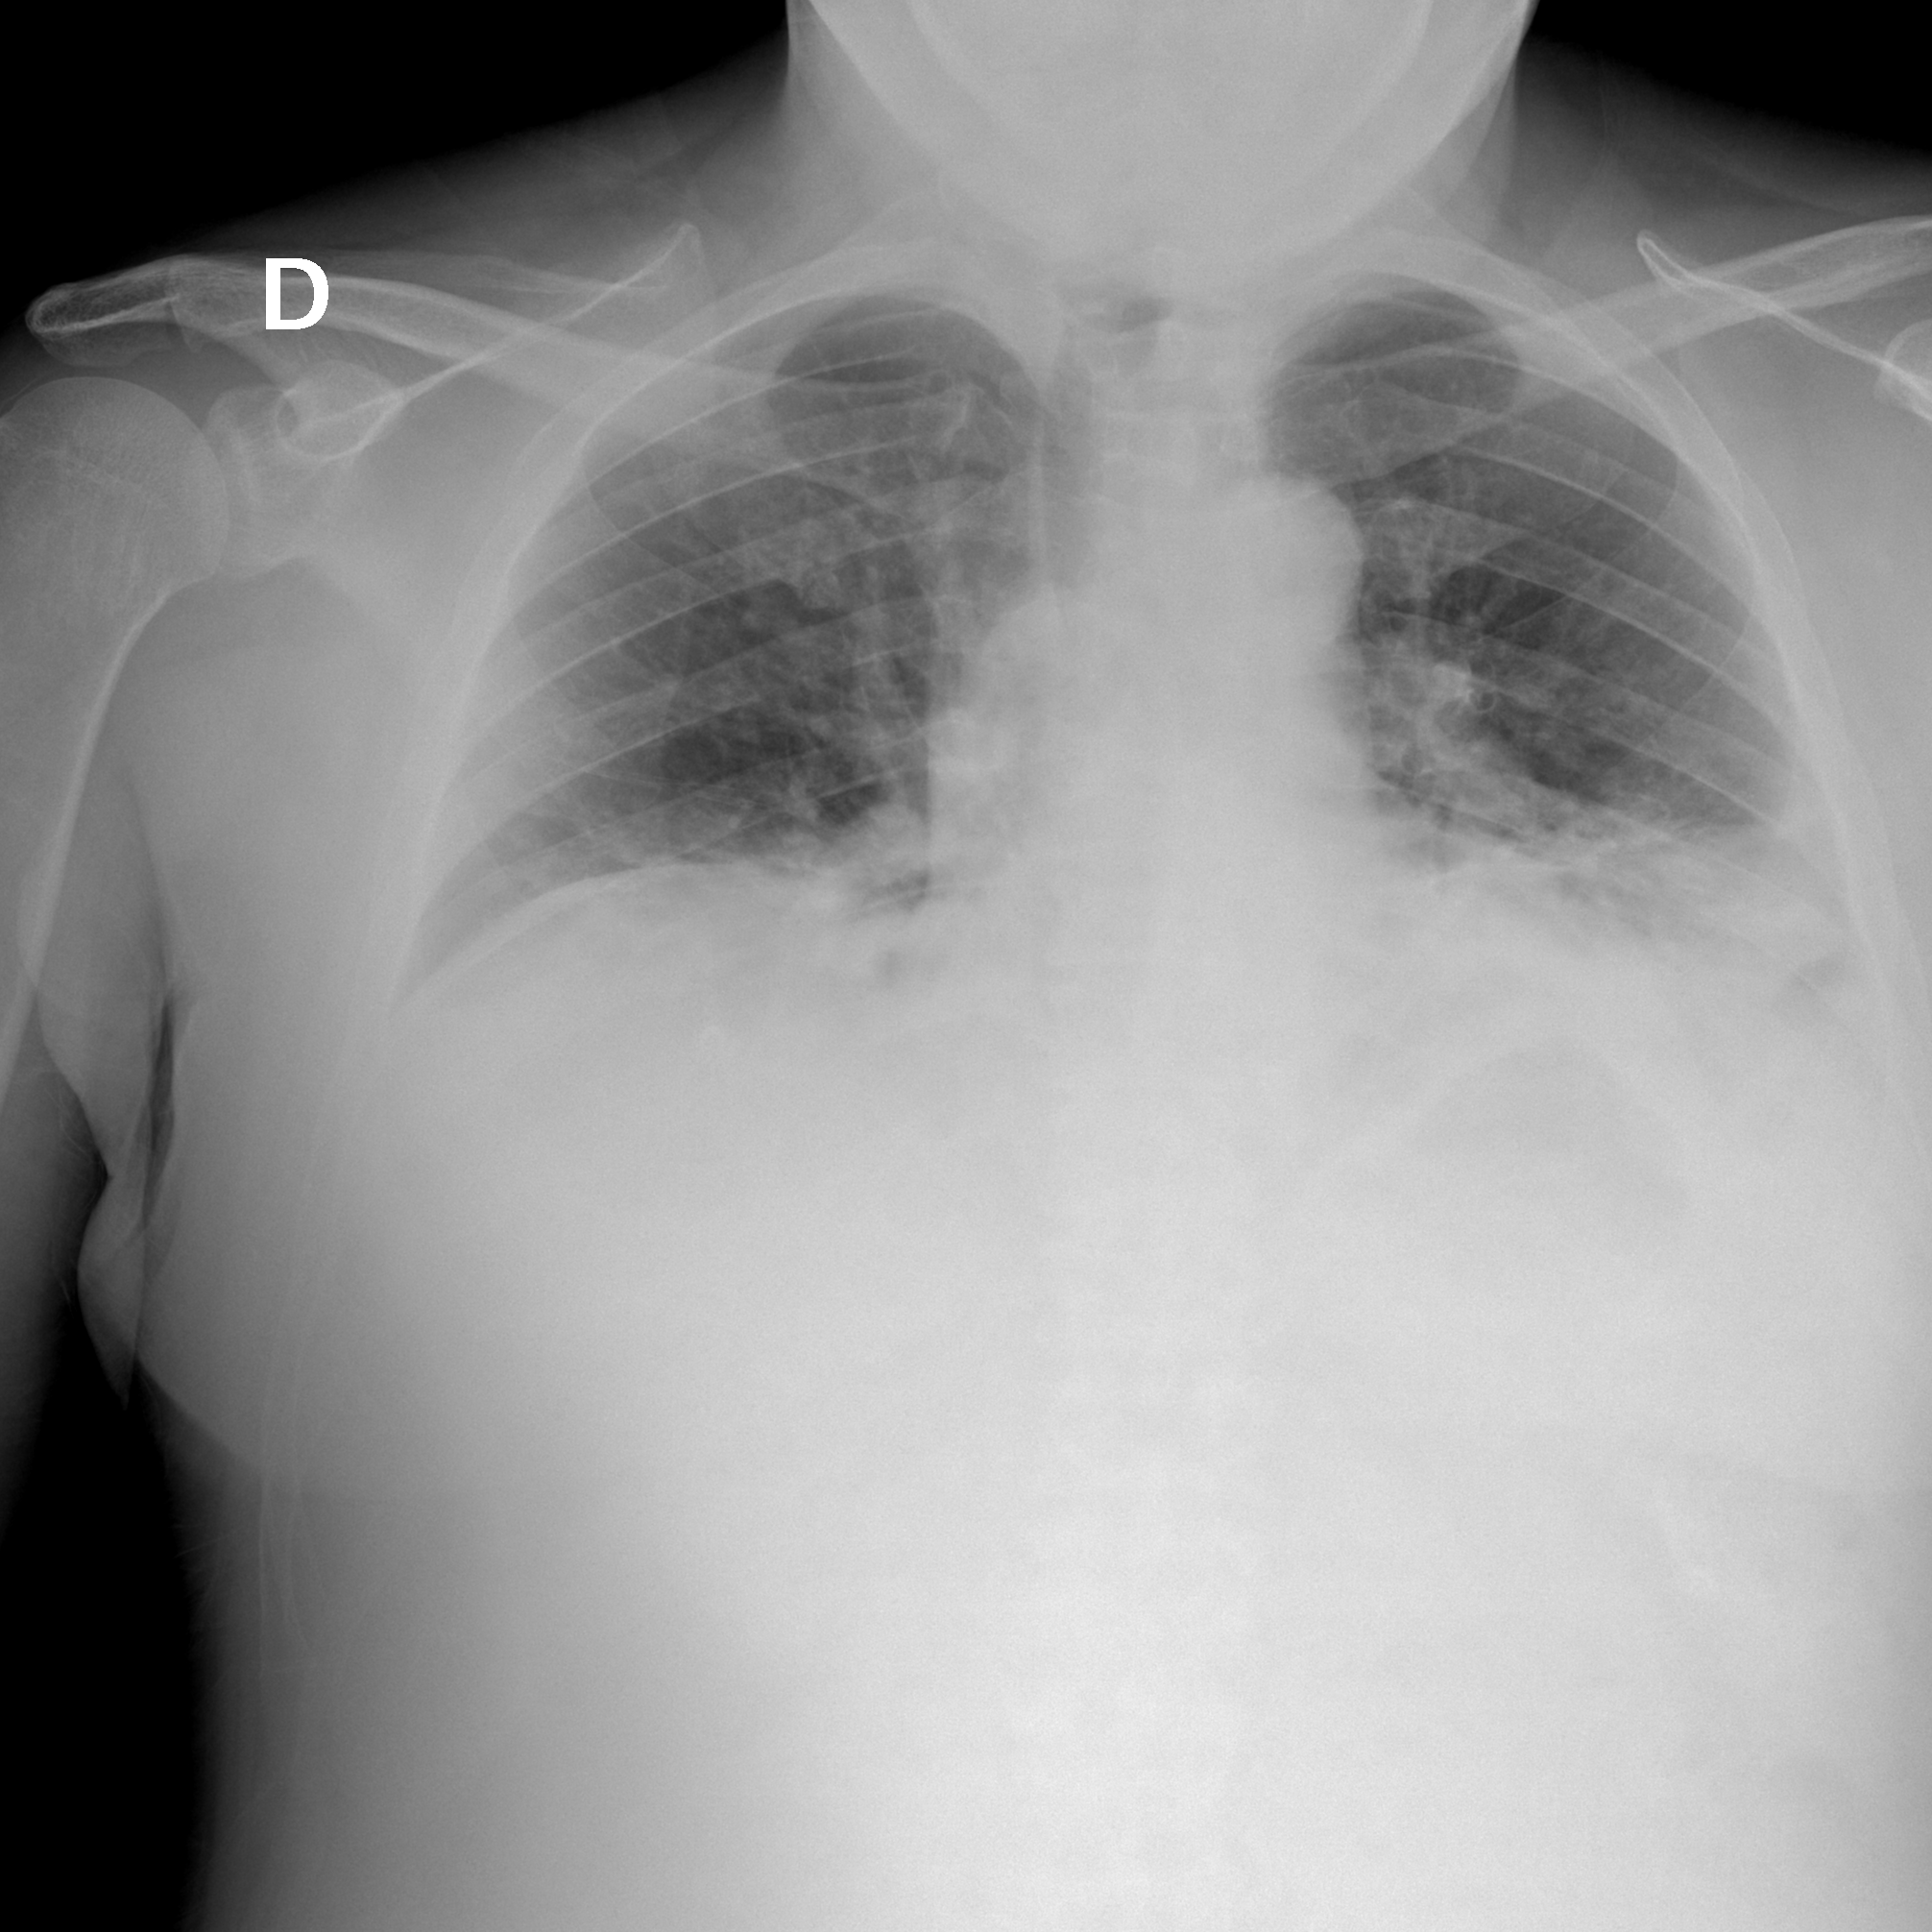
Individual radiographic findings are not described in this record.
Study: chest radiograph
View: anteroposterior (AP)
SARS-CoV-2 swab result: positive (virus detected)